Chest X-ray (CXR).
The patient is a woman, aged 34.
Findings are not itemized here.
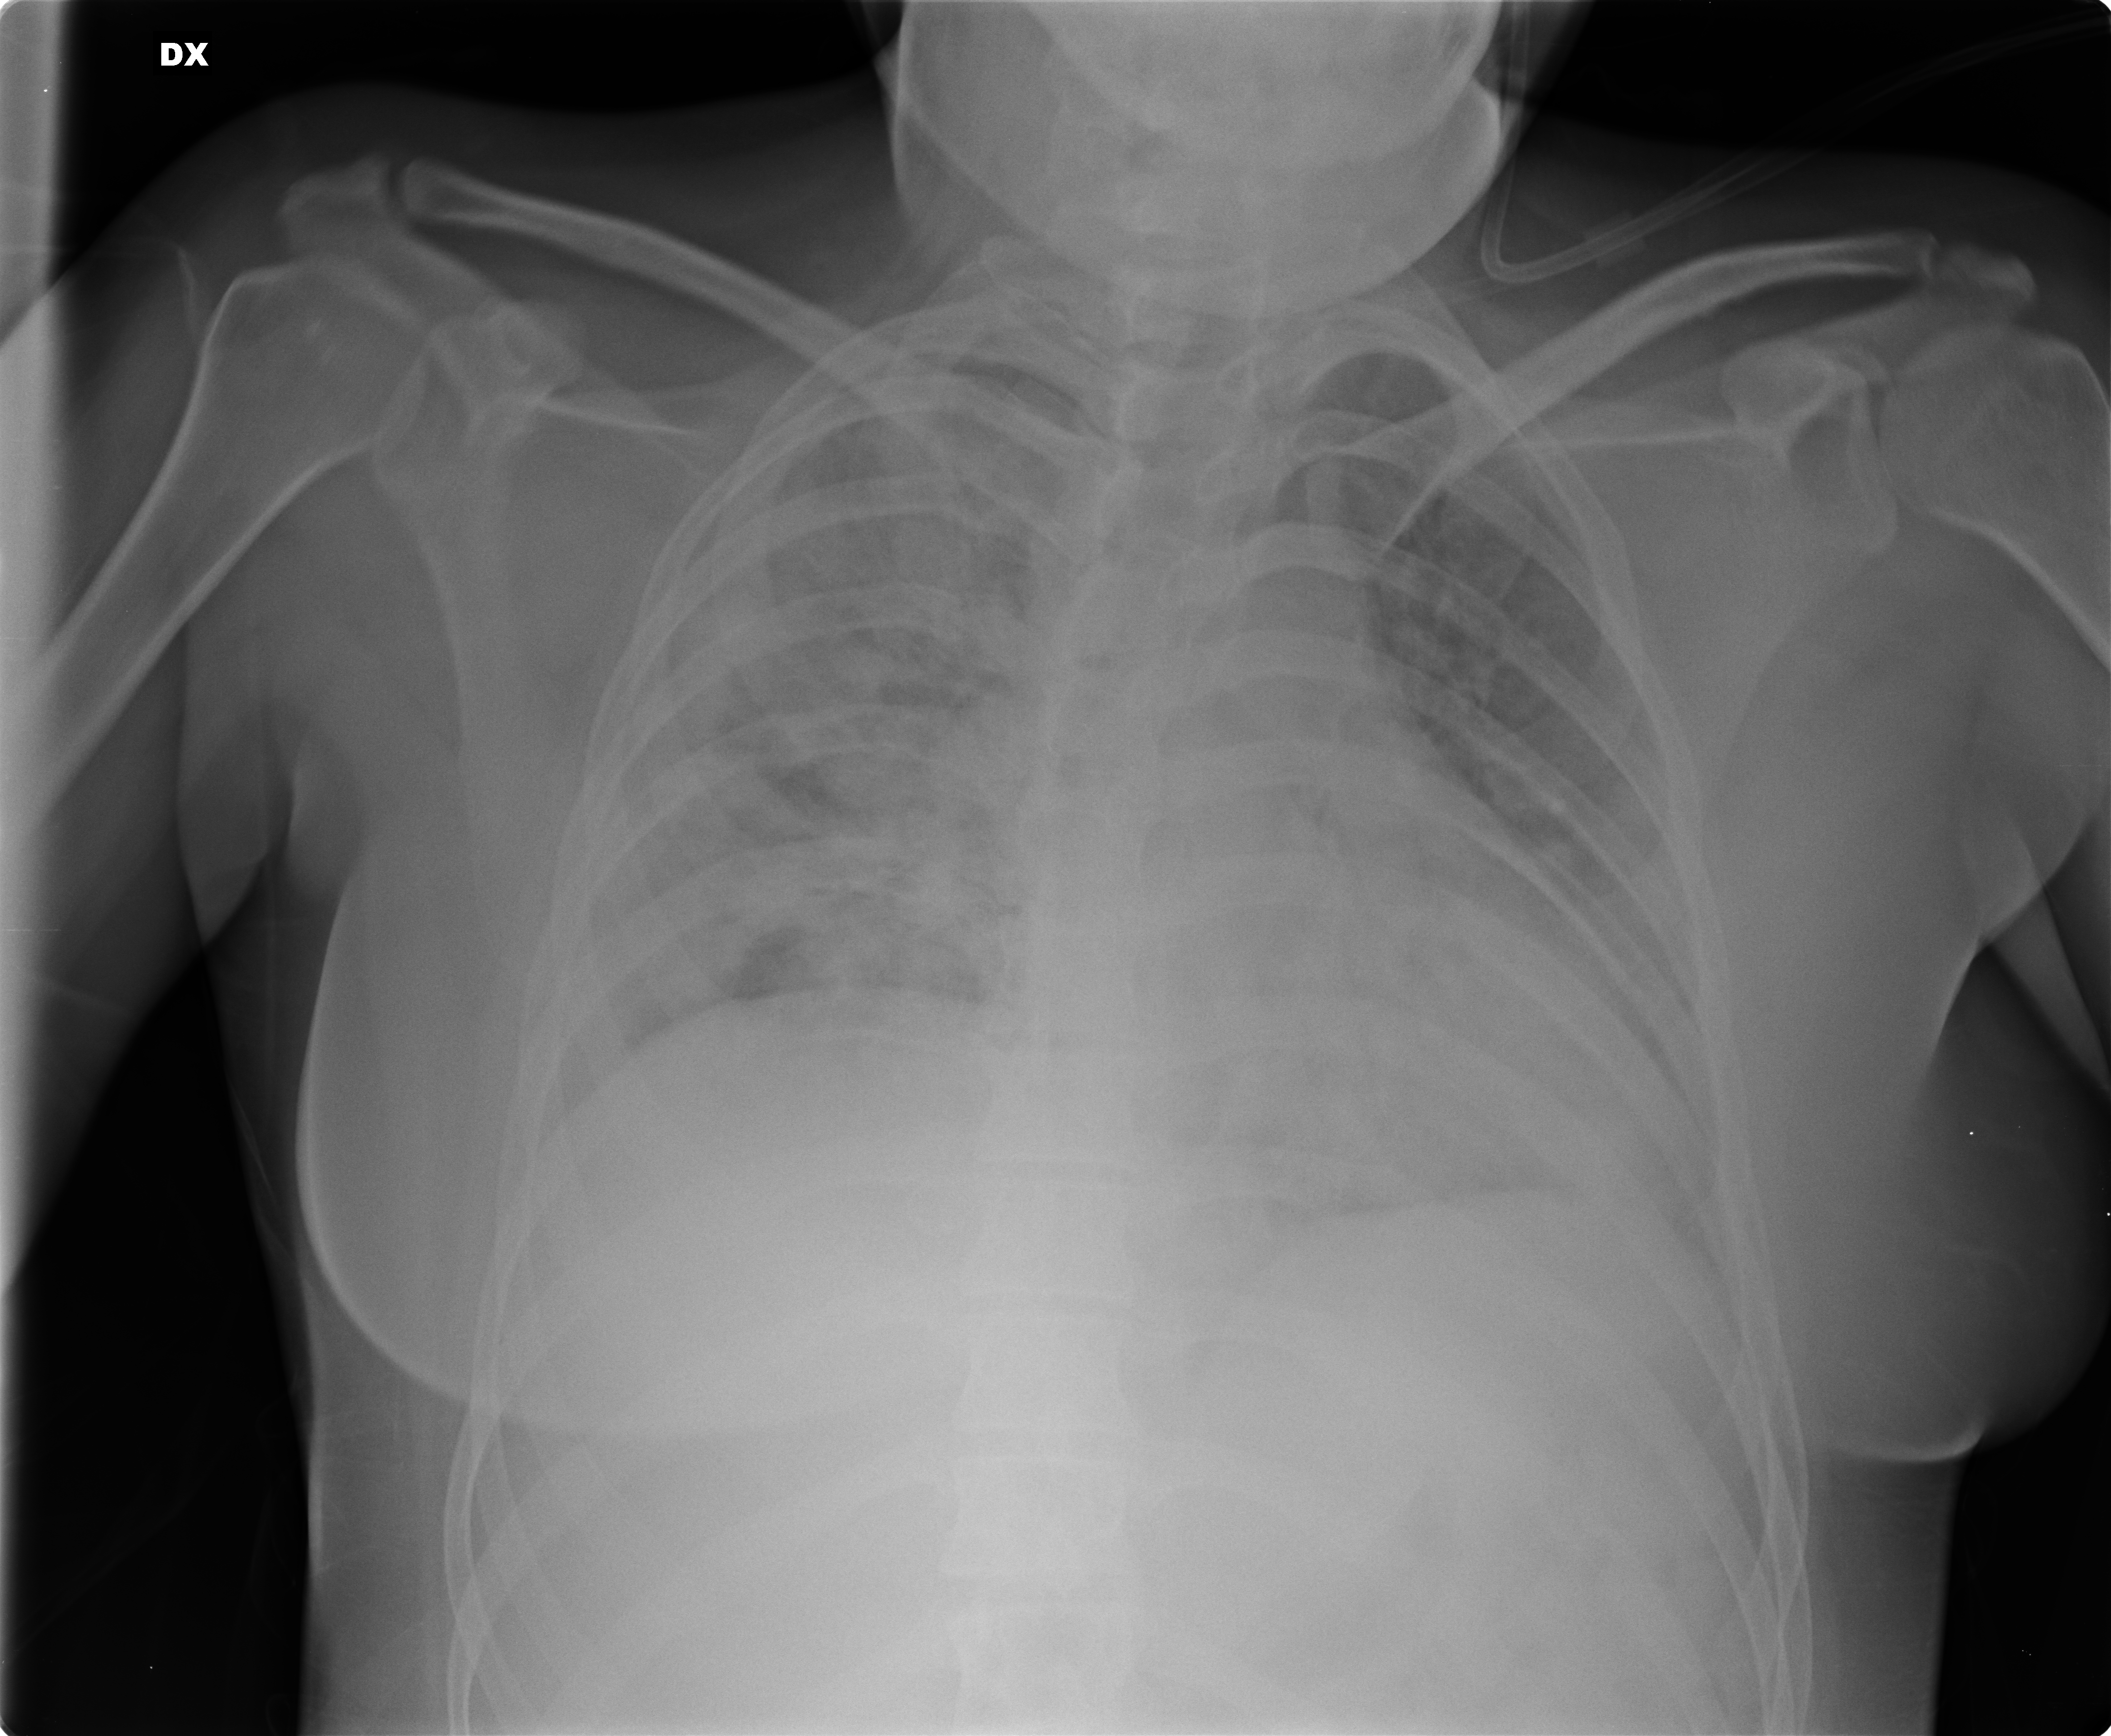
The nasopharyngeal swab was positive for SARS-CoV-2.
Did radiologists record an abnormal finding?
Yes. Radiologists recorded an abnormal finding.